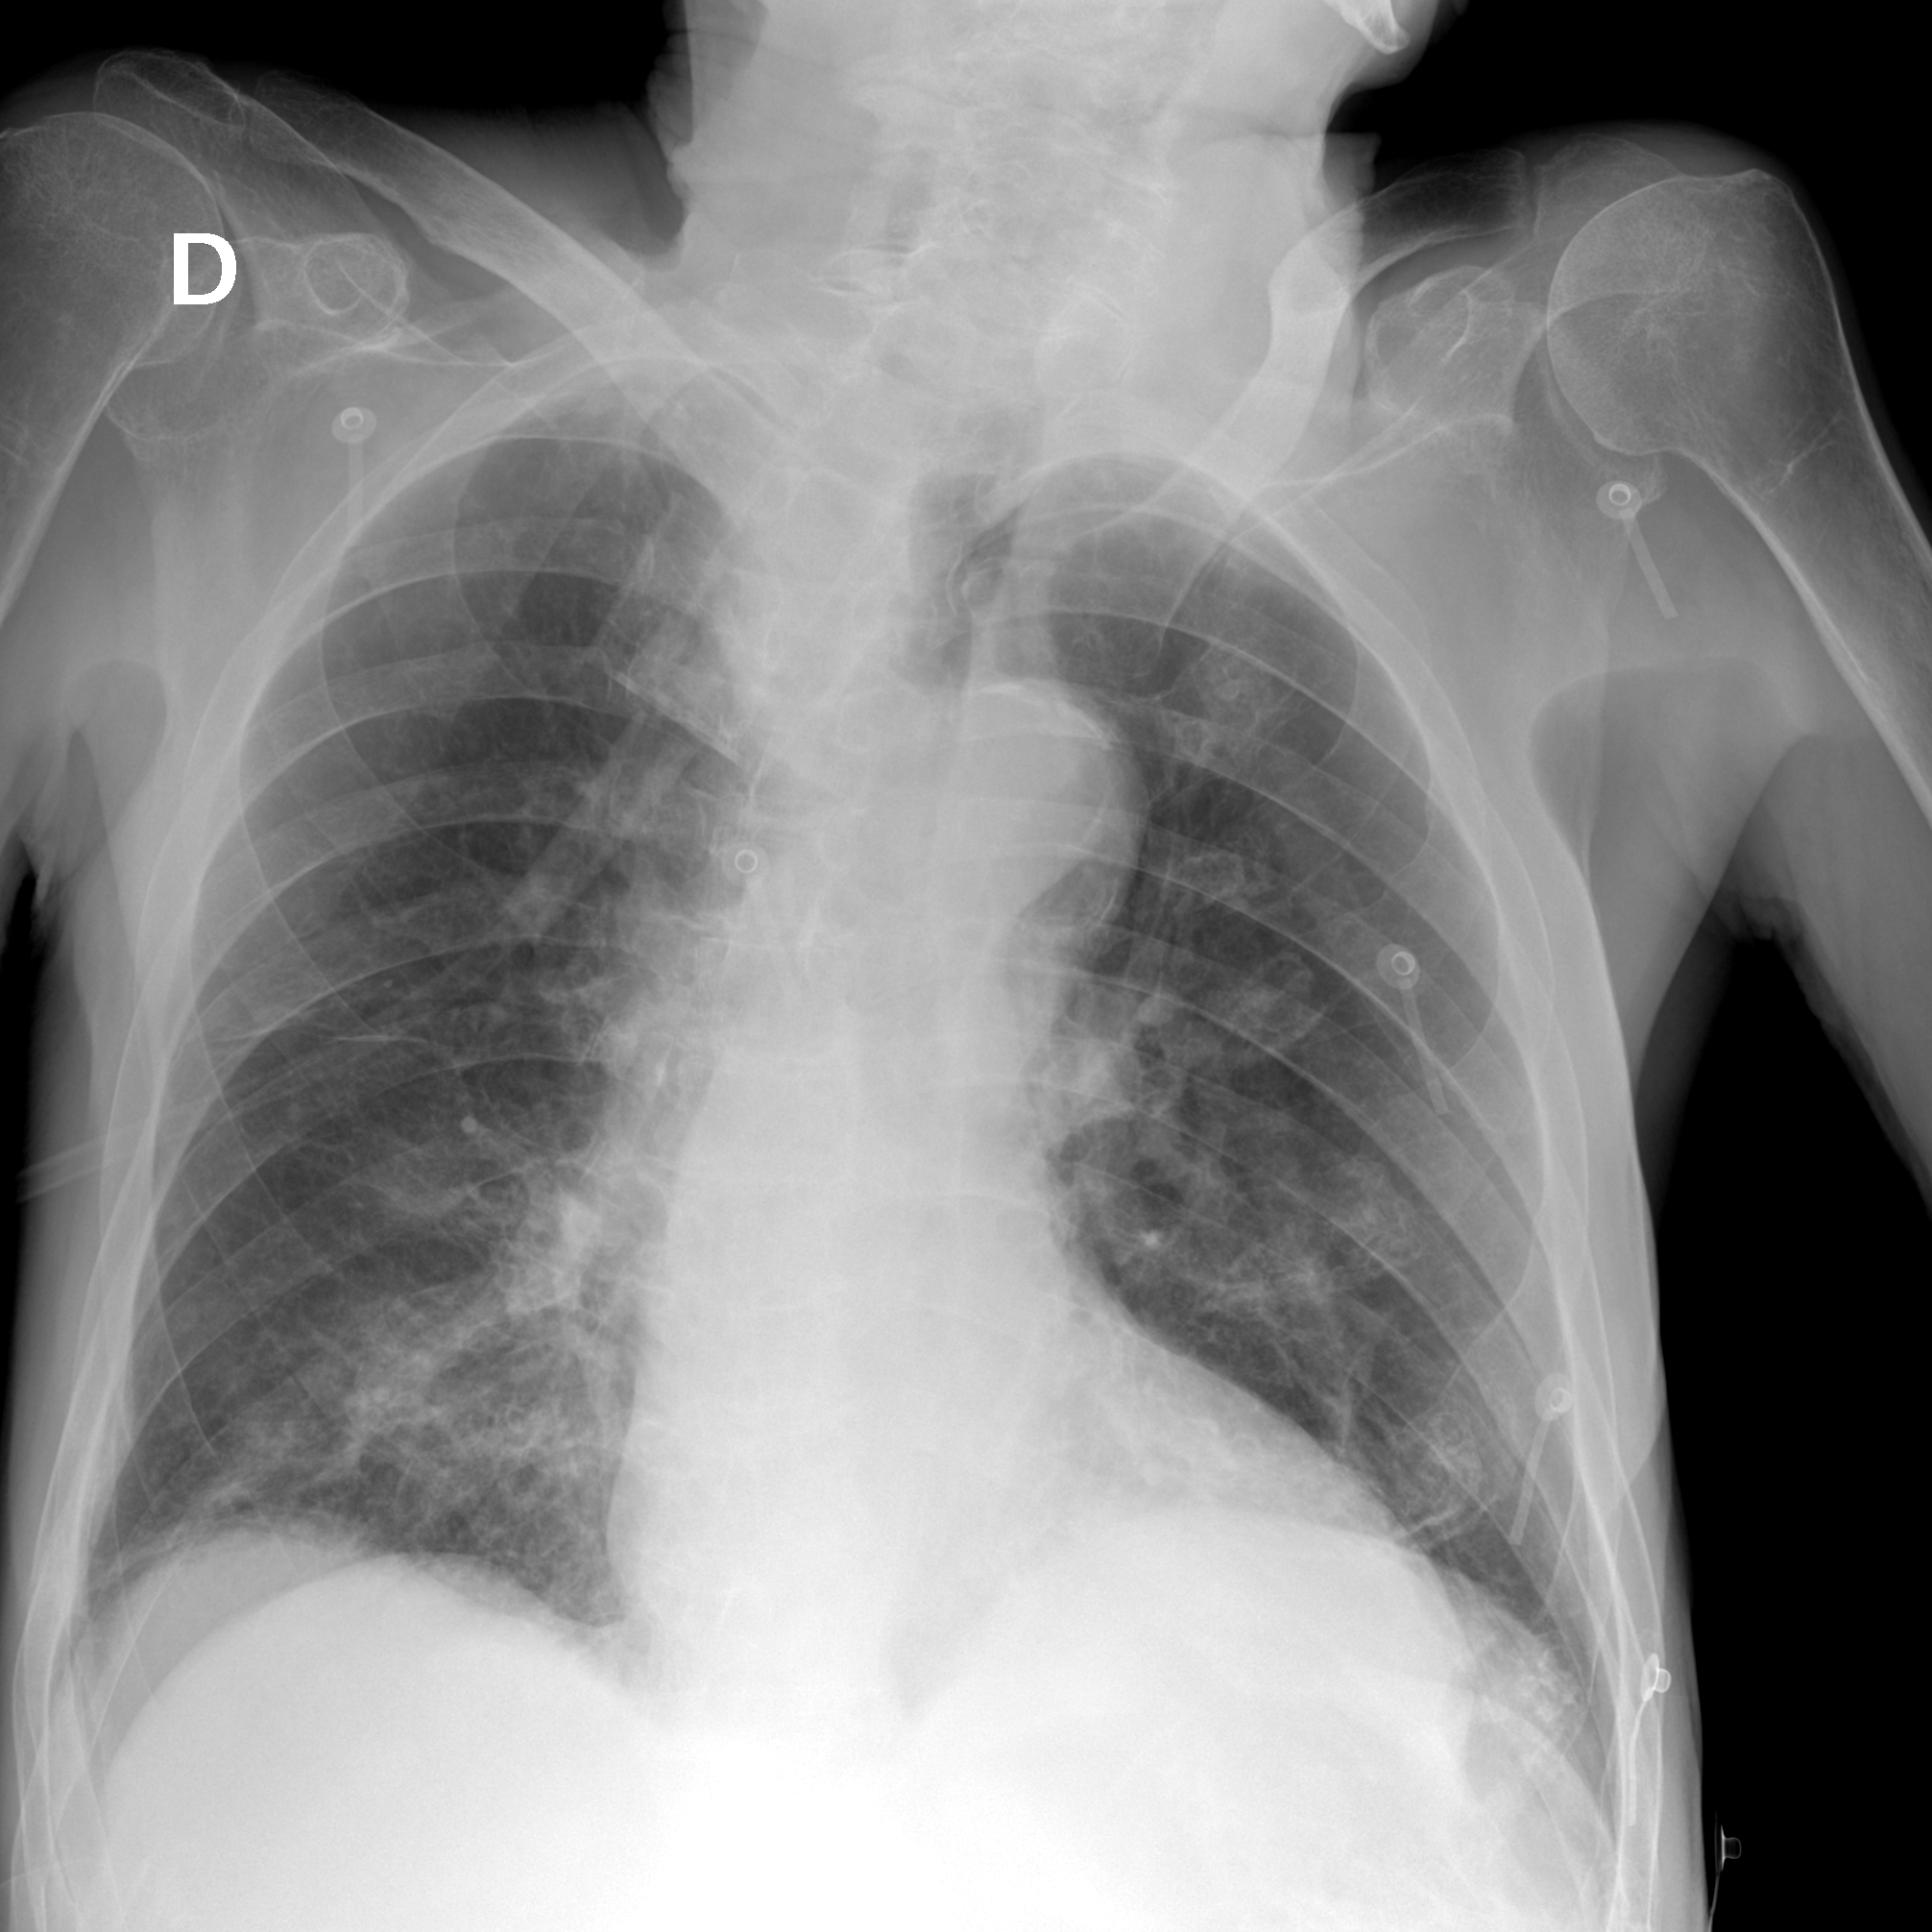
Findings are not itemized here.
{"exam": "chest radiograph", "projection": "AP (anteroposterior)", "covid19_swab": "positive"}